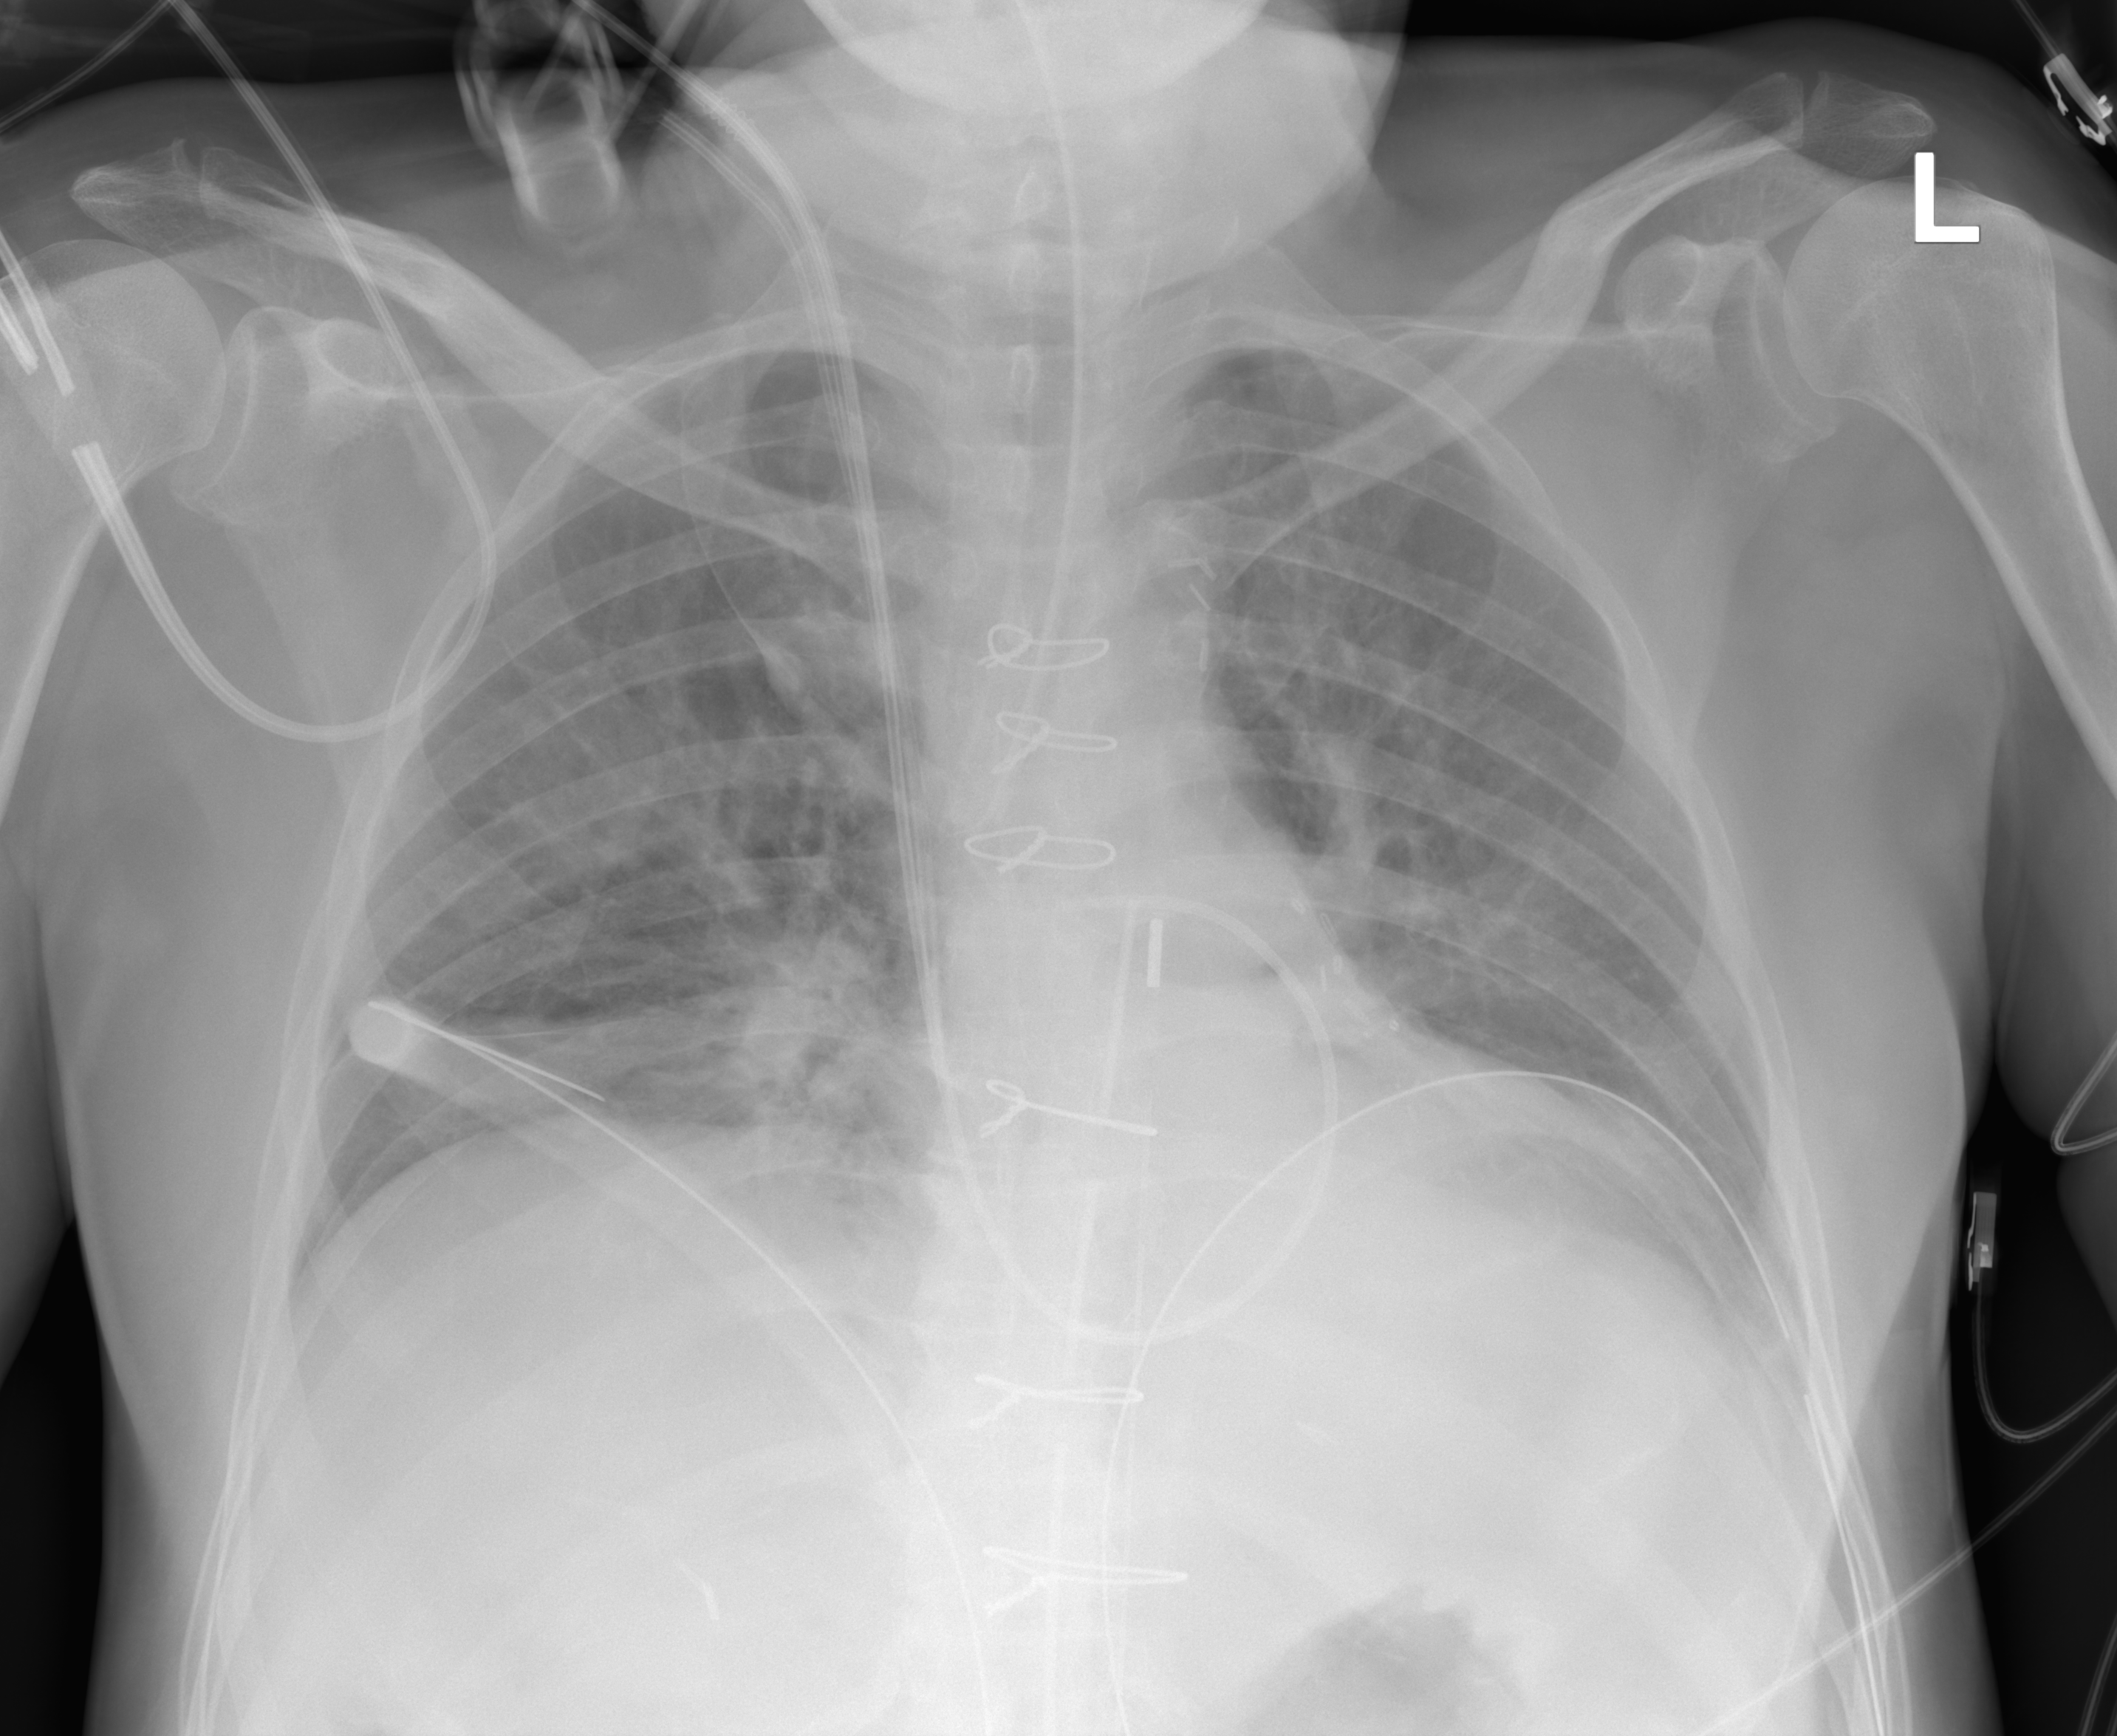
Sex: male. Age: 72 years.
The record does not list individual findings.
CXR, anteroposterior (AP).
LABORATORY (SARS-CoV-2, nasopharyngeal swab):
Positive (virus detected).
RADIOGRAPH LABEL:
Abnormal finding present.